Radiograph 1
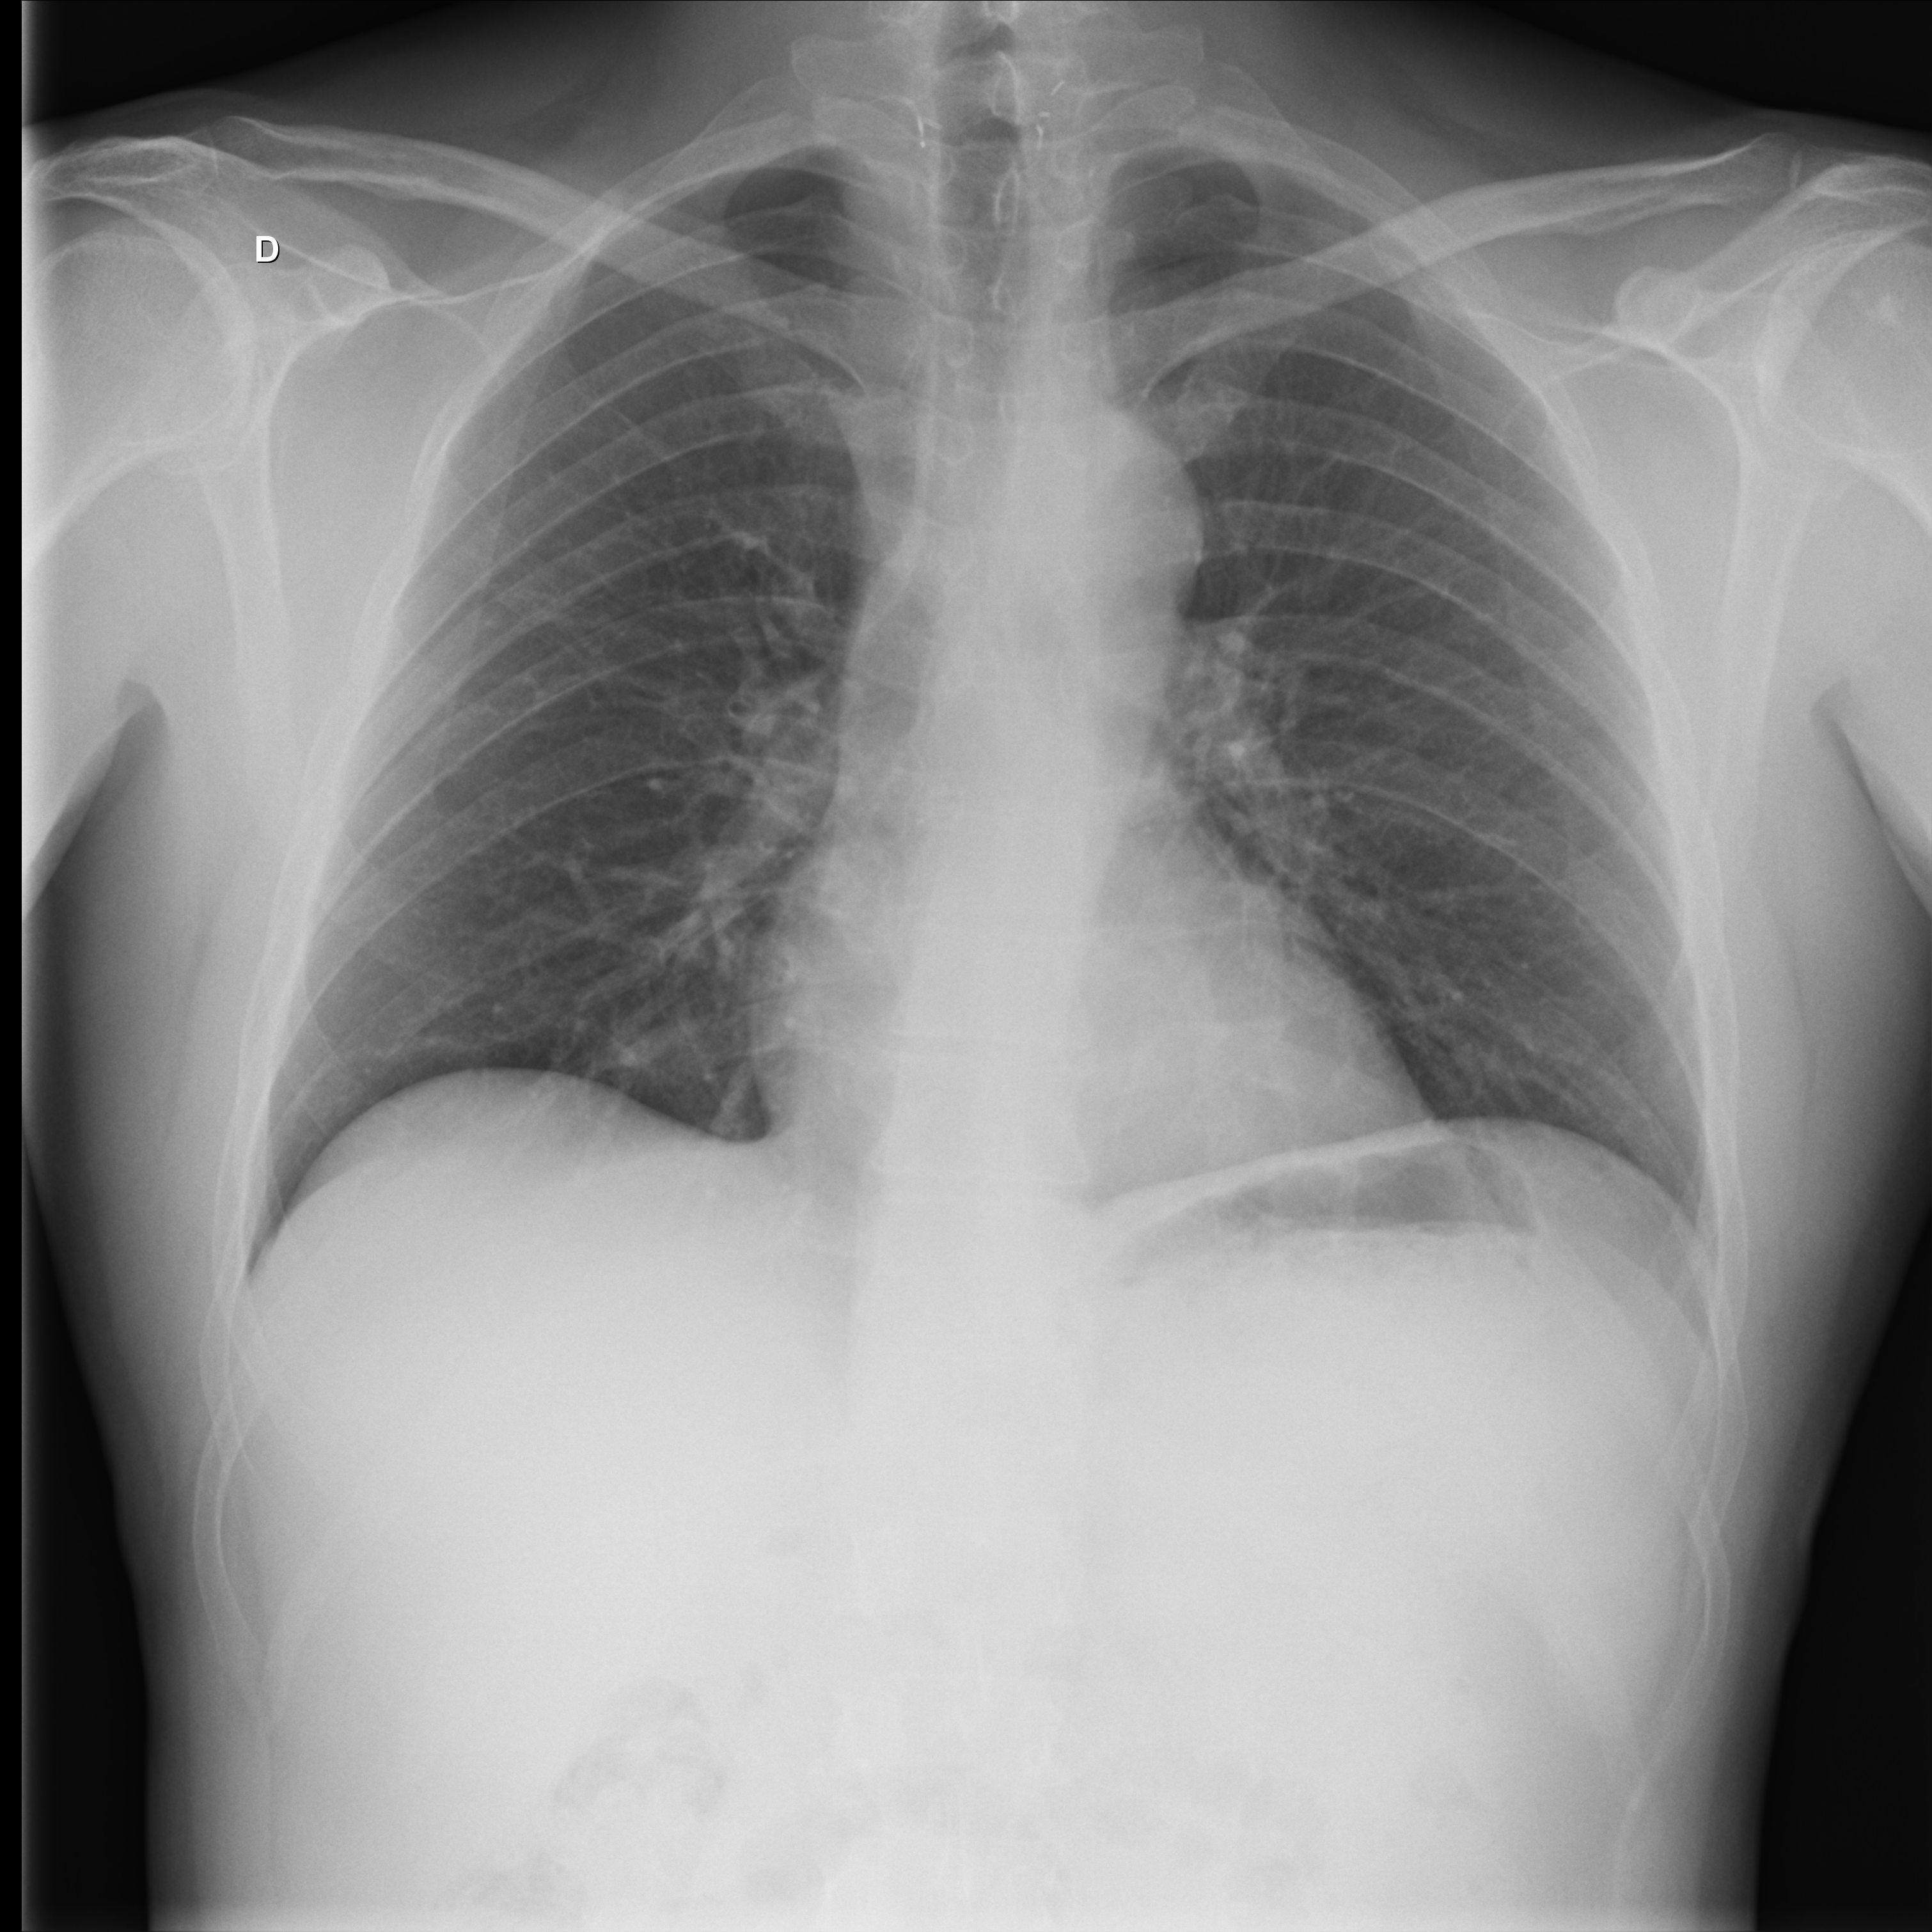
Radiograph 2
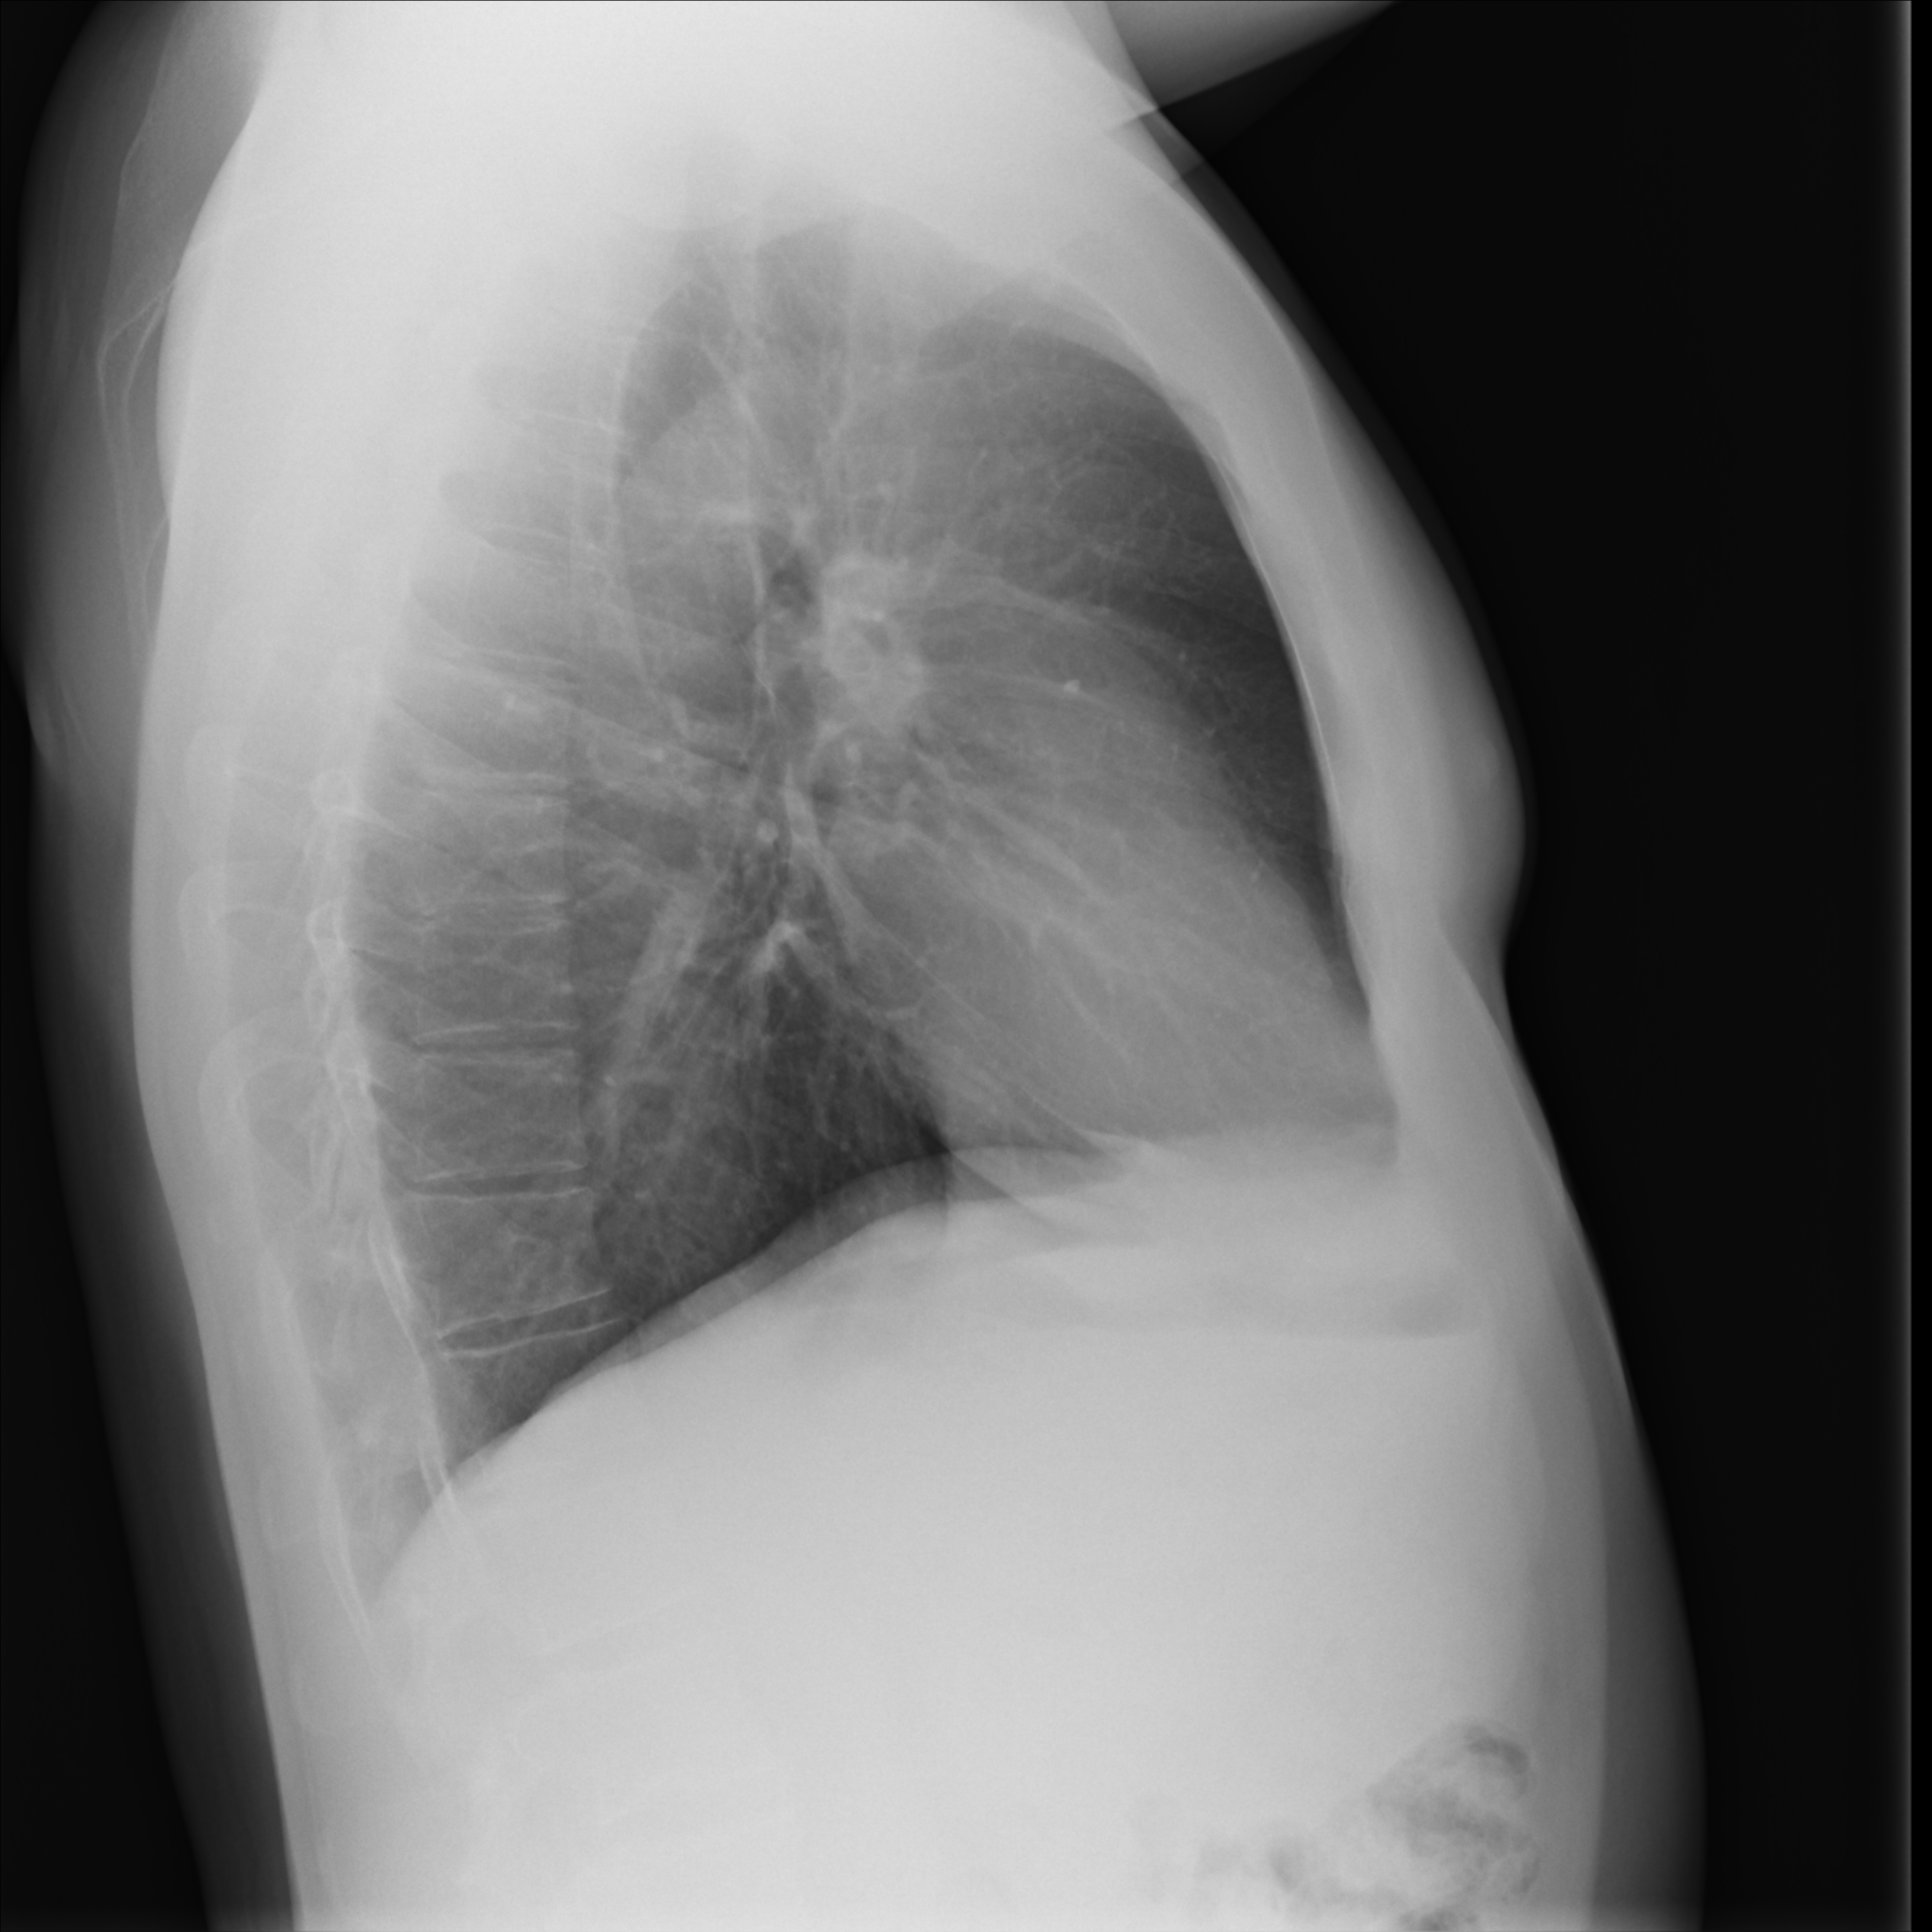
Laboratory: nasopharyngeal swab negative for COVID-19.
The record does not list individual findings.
Study: chest X-ray
View: PA (Radiograph 1), lateral (Radiograph 2)
Finding label: no apparent lung finding recorded